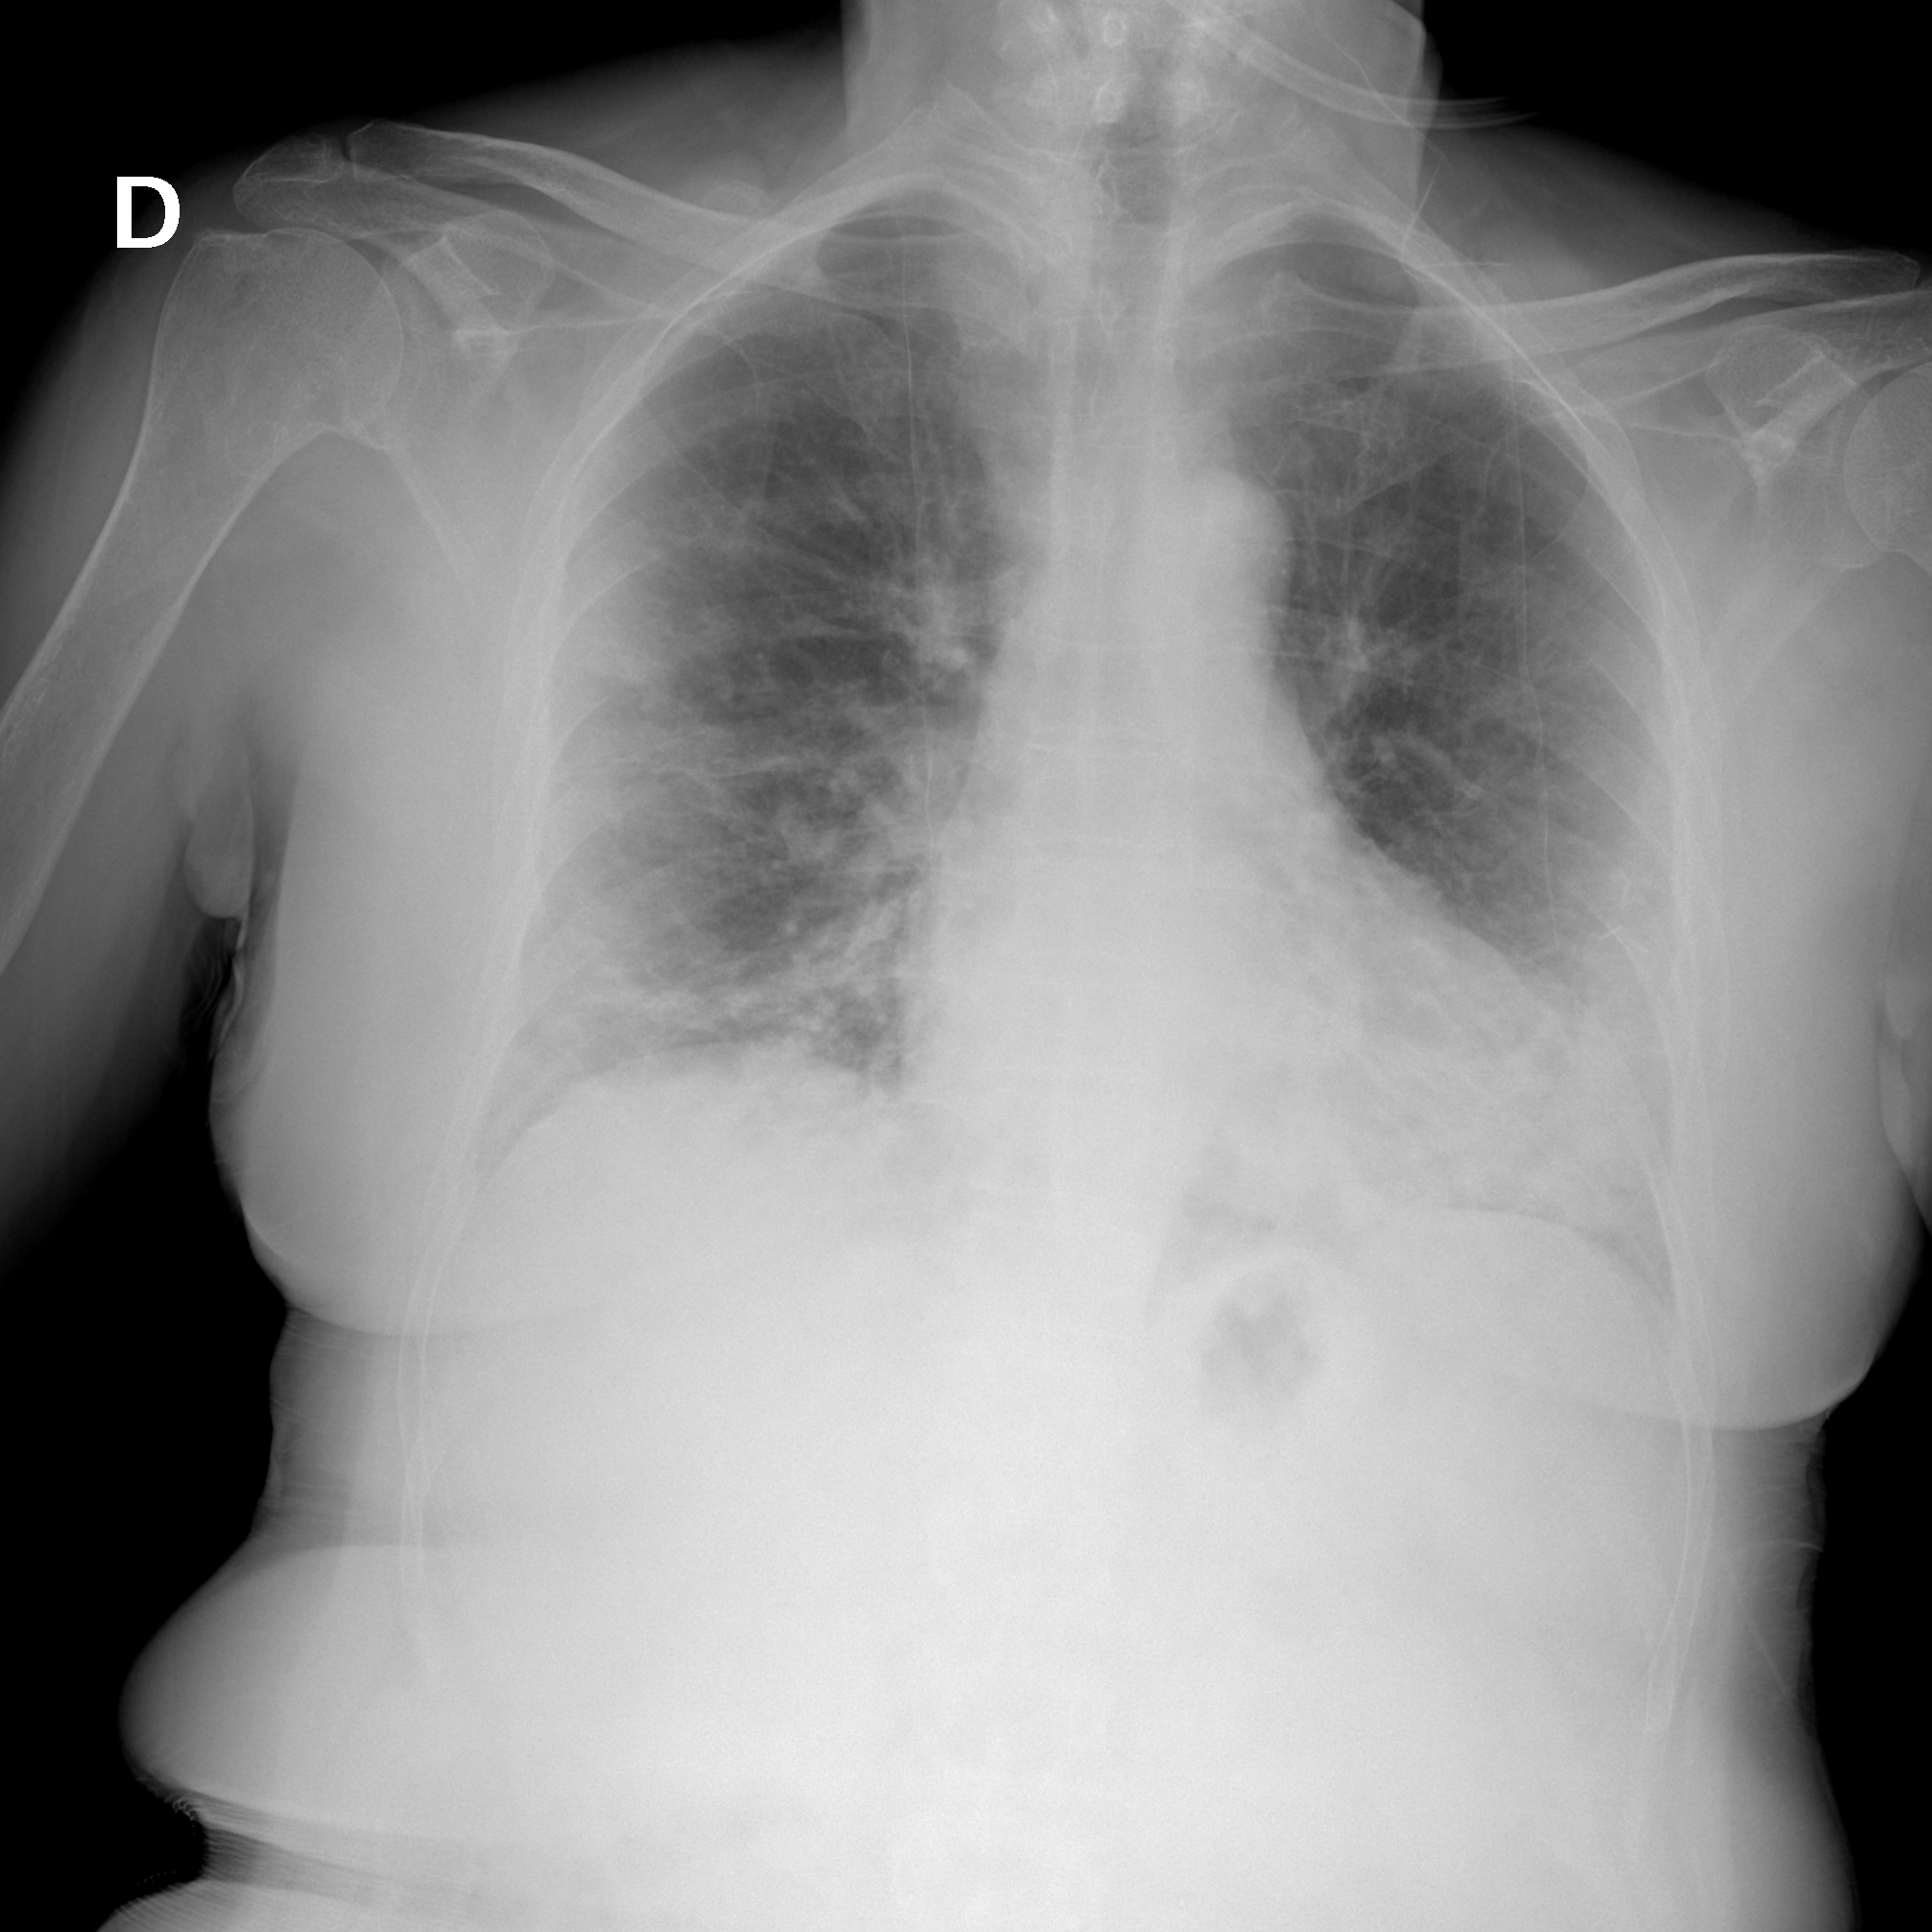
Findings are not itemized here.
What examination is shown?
Plain film of the chest, AP (anteroposterior) view.
A nasopharyngeal swab confirmed SARS-CoV-2 infection in this patient.